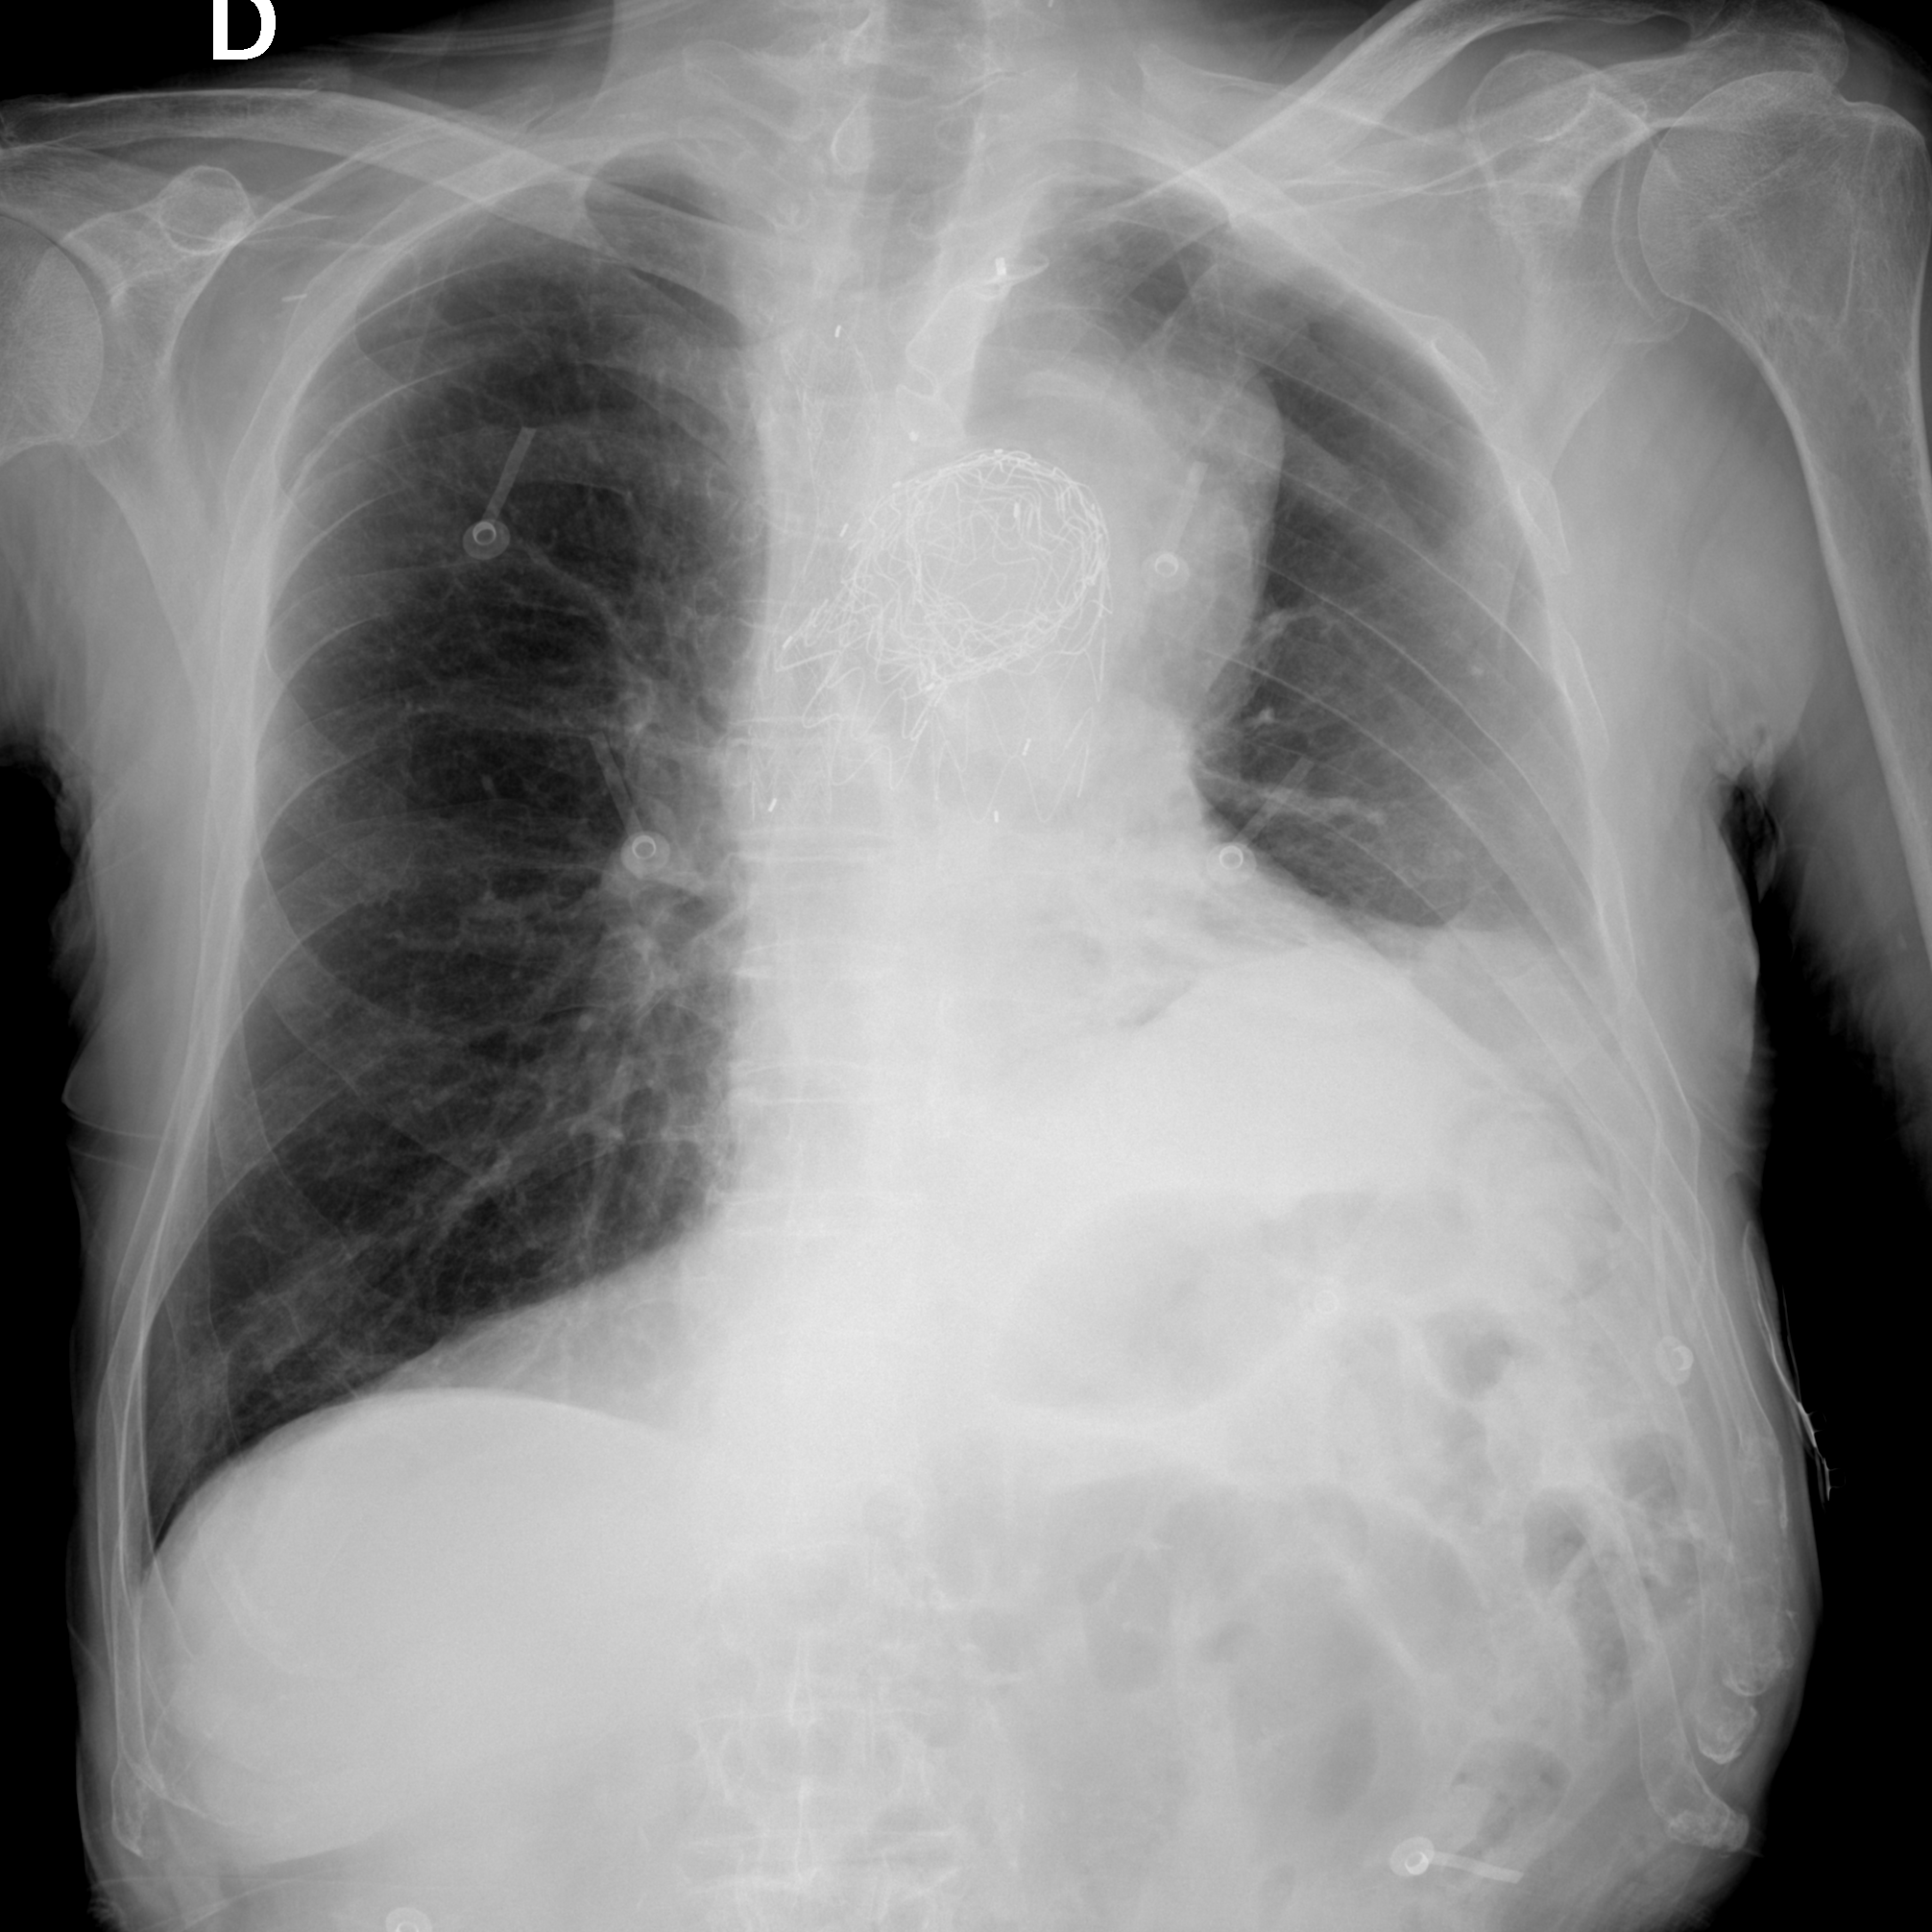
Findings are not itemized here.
CXR, anteroposterior (AP).
The patient tested positive for COVID-19 on a nasopharyngeal swab.